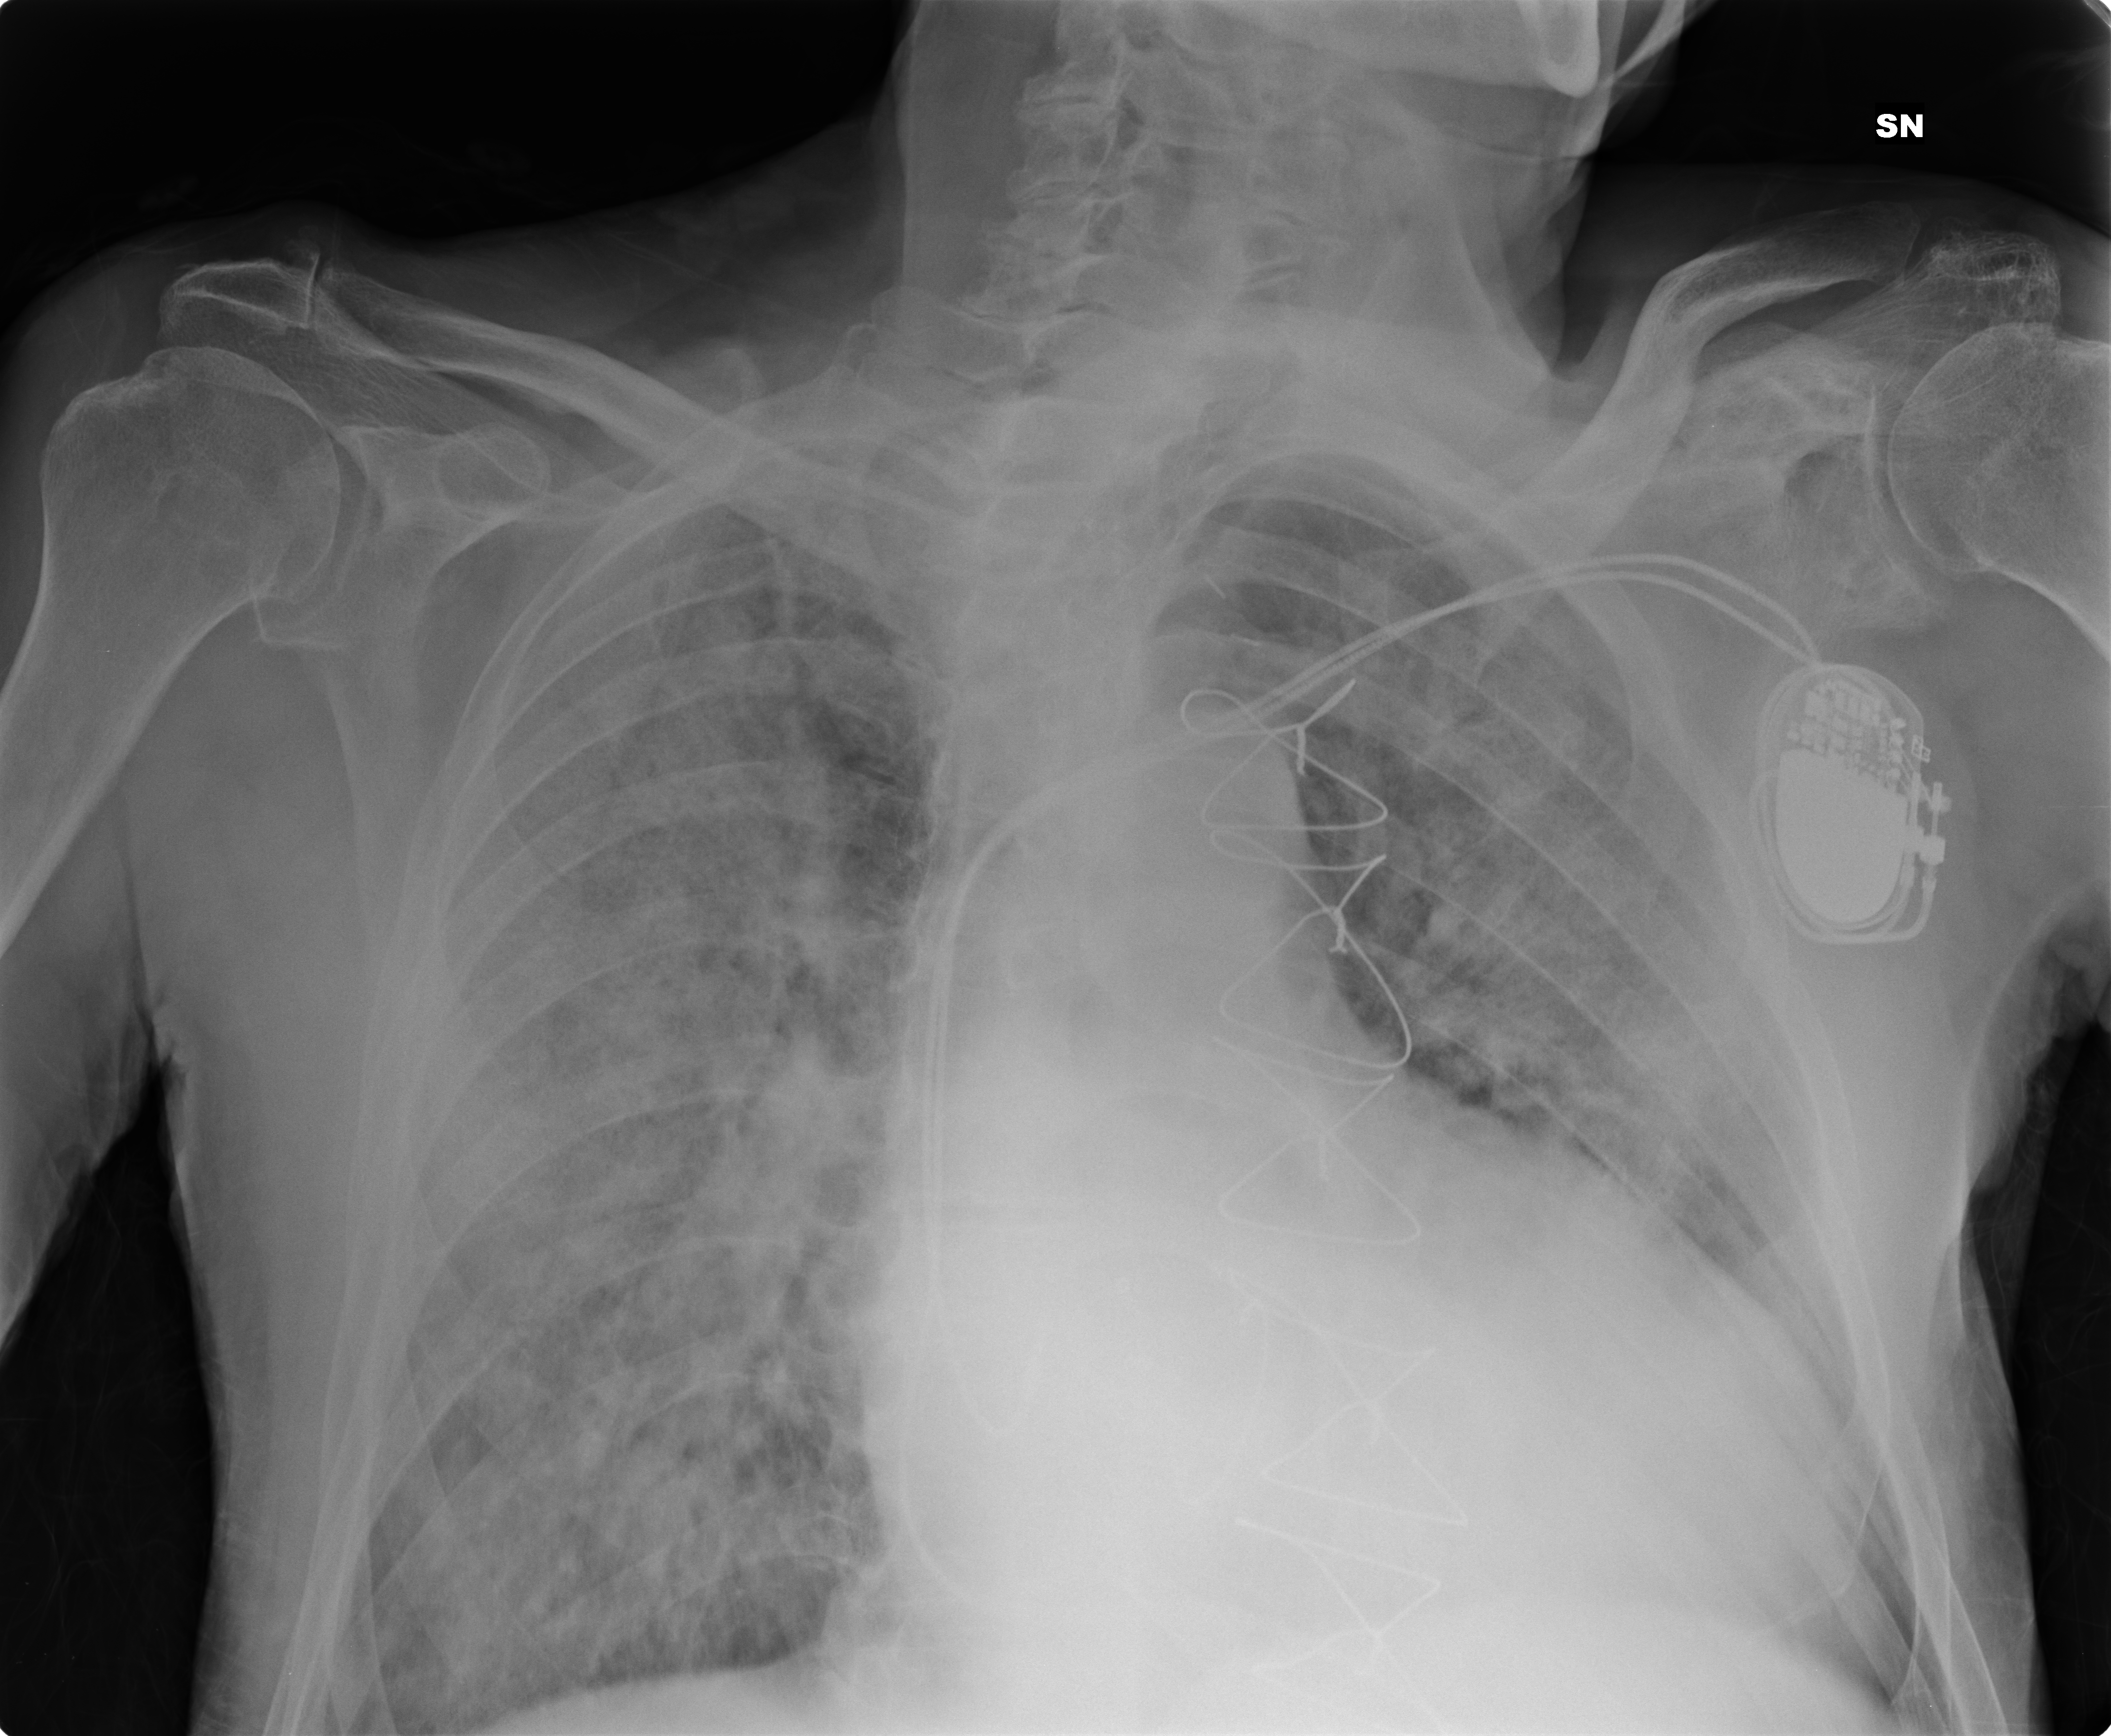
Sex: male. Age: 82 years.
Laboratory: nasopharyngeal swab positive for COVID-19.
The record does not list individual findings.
Chest X-ray.
A radiological abnormality was recorded on review by radiologists.